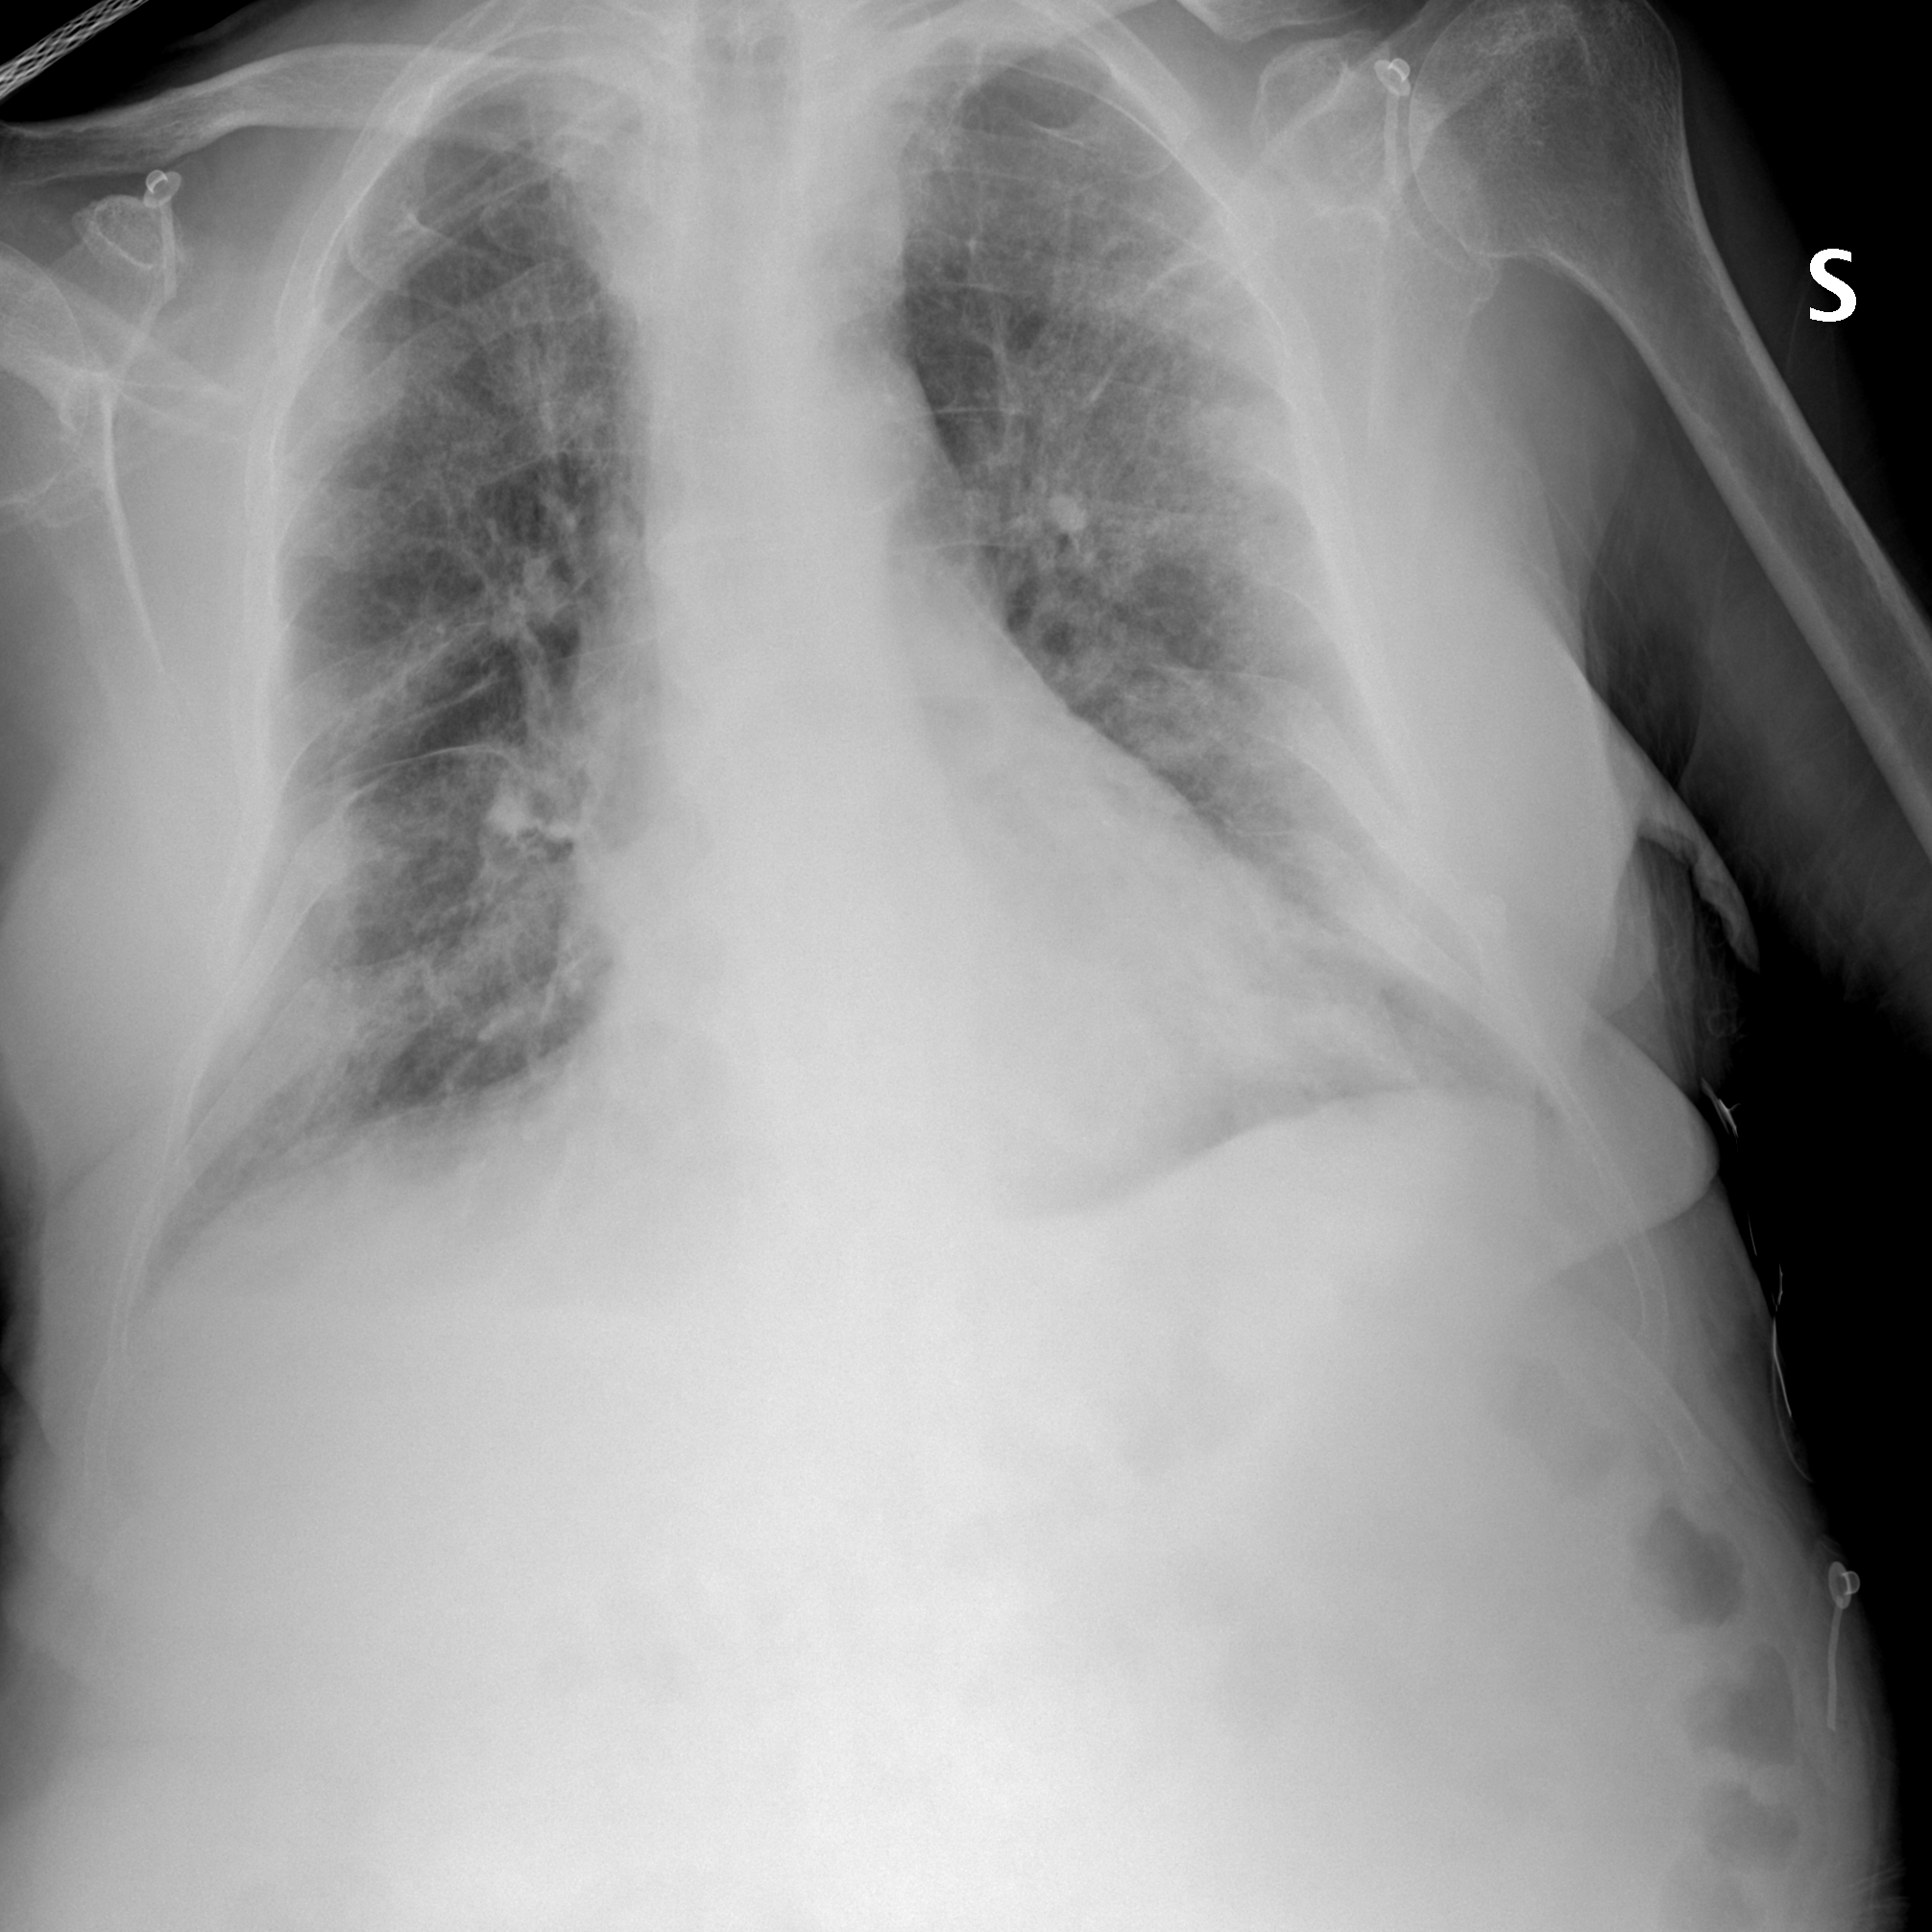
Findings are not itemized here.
Radiograph of the thorax, AP projection.
The nasopharyngeal swab was positive for SARS-CoV-2.